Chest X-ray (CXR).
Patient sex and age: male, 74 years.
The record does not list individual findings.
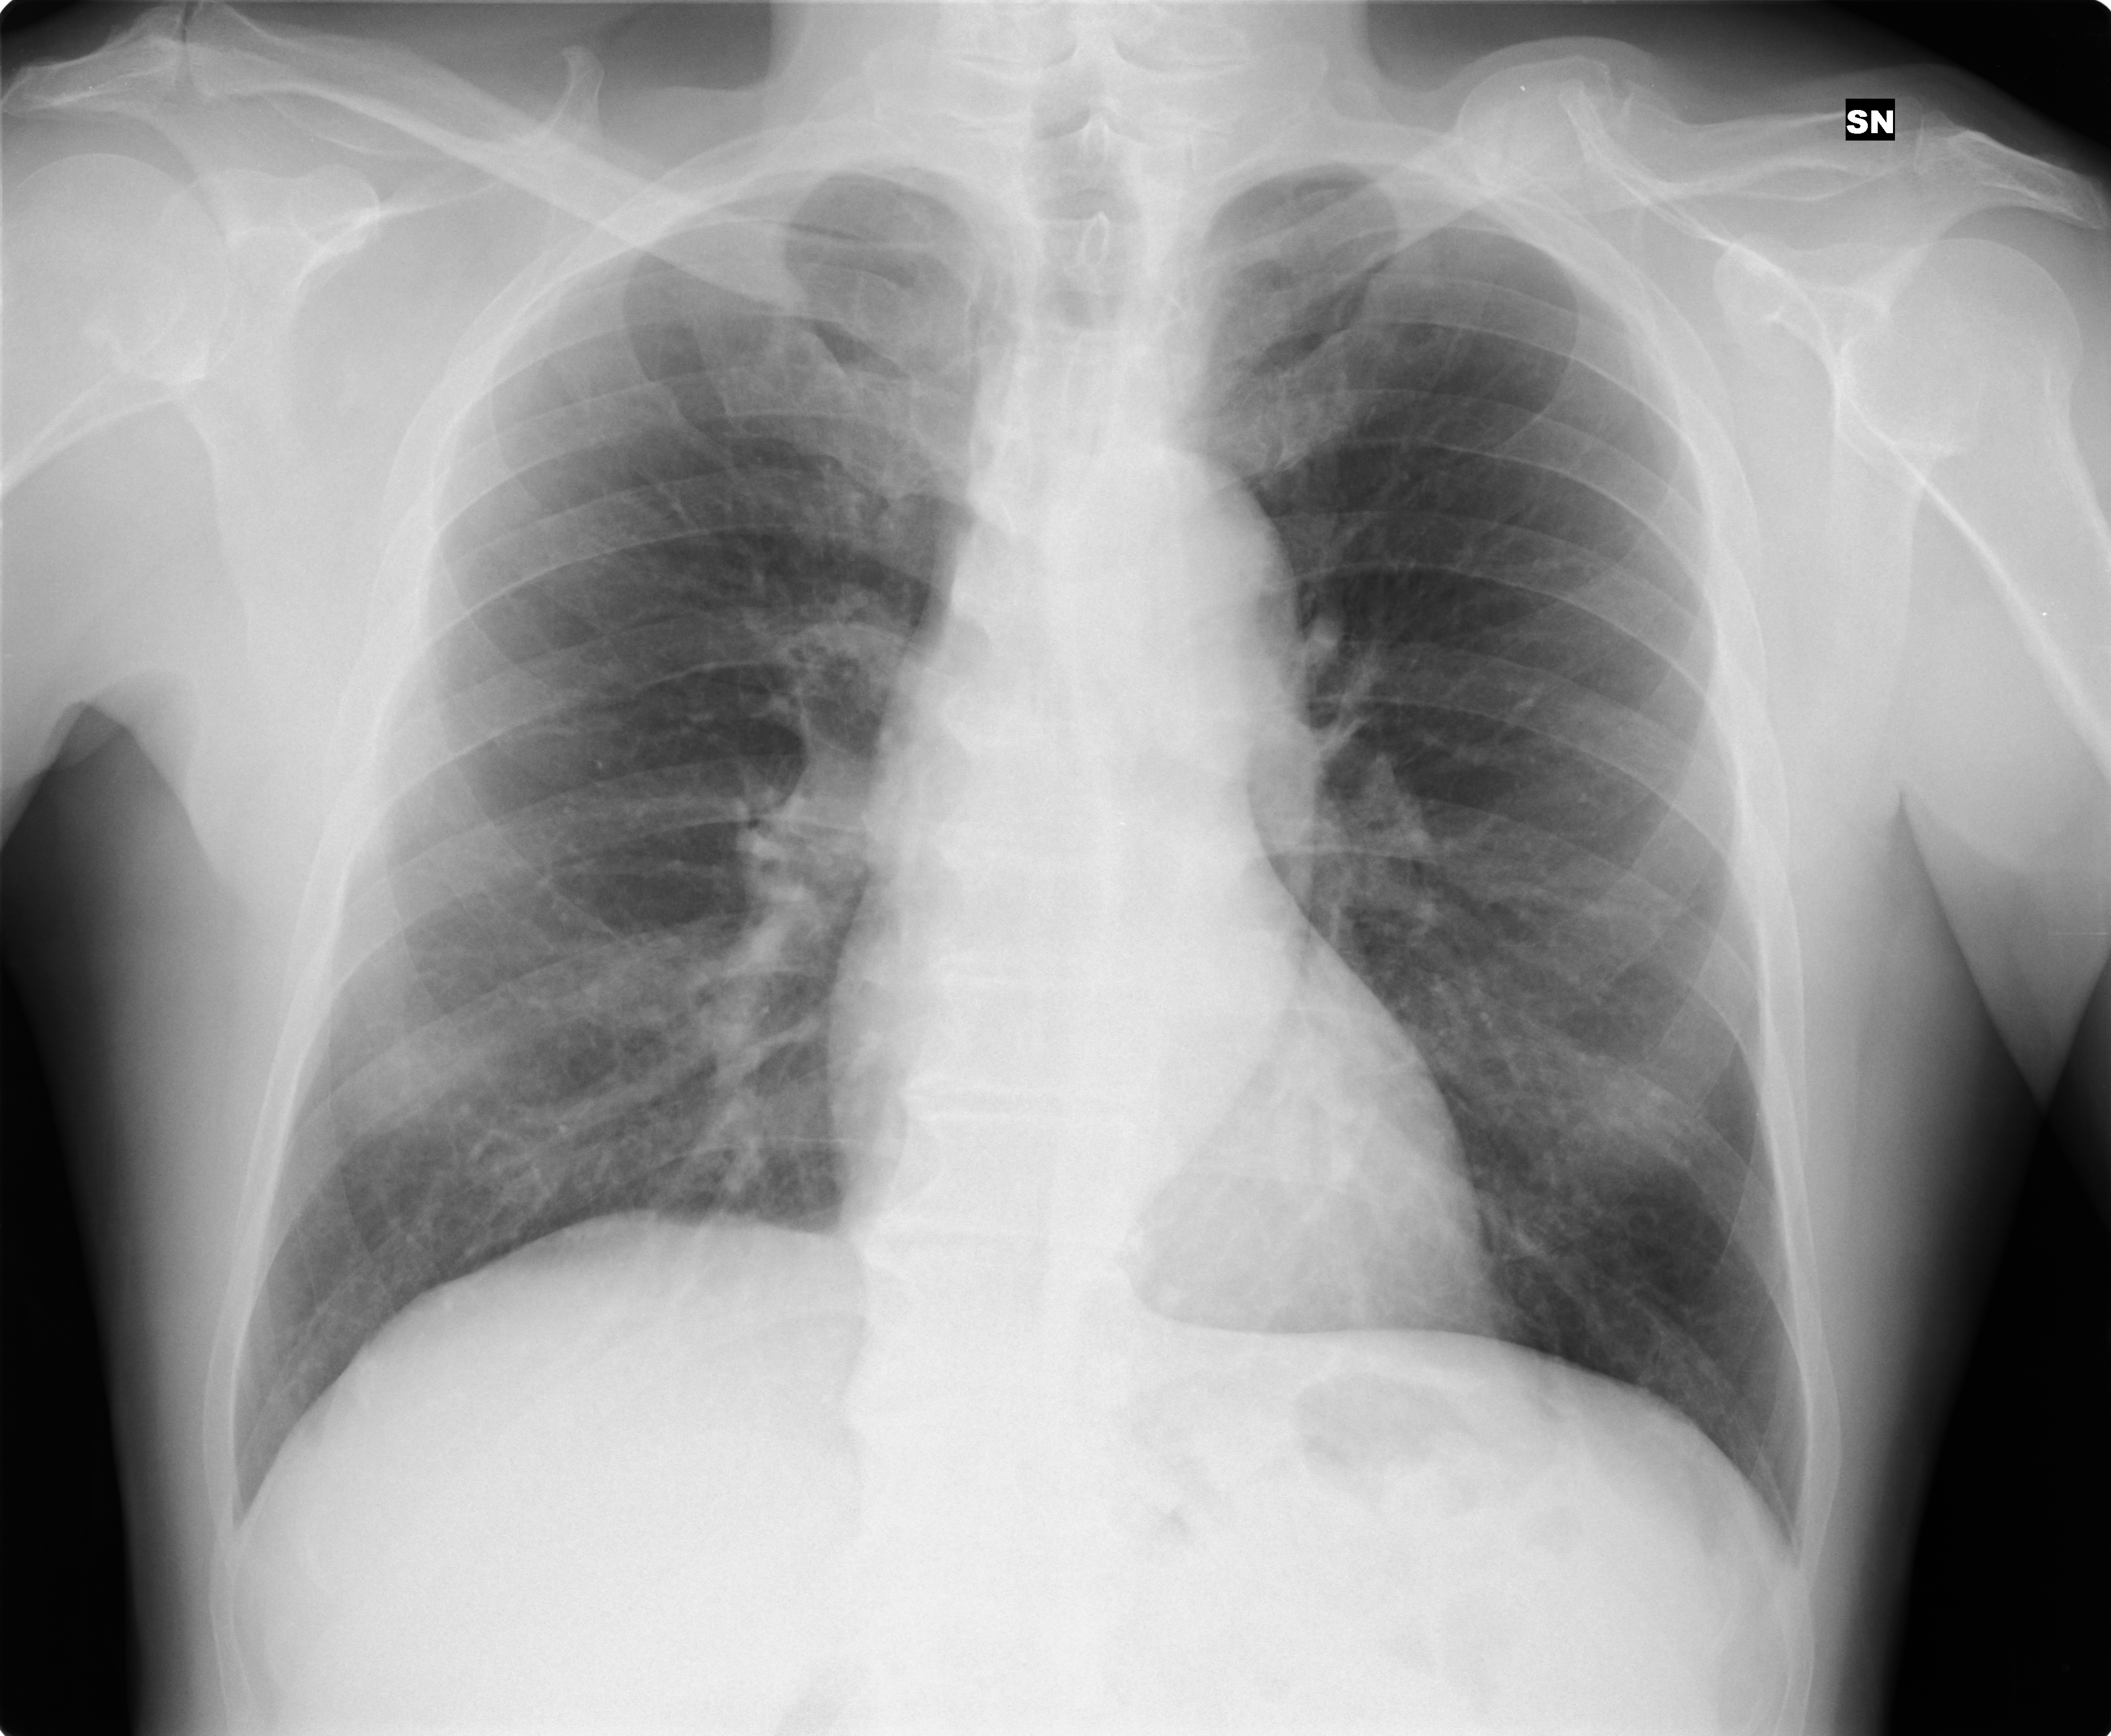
LABORATORY (SARS-CoV-2, nasopharyngeal swab):
Negative.
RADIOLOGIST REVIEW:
No apparent lung finding recorded.